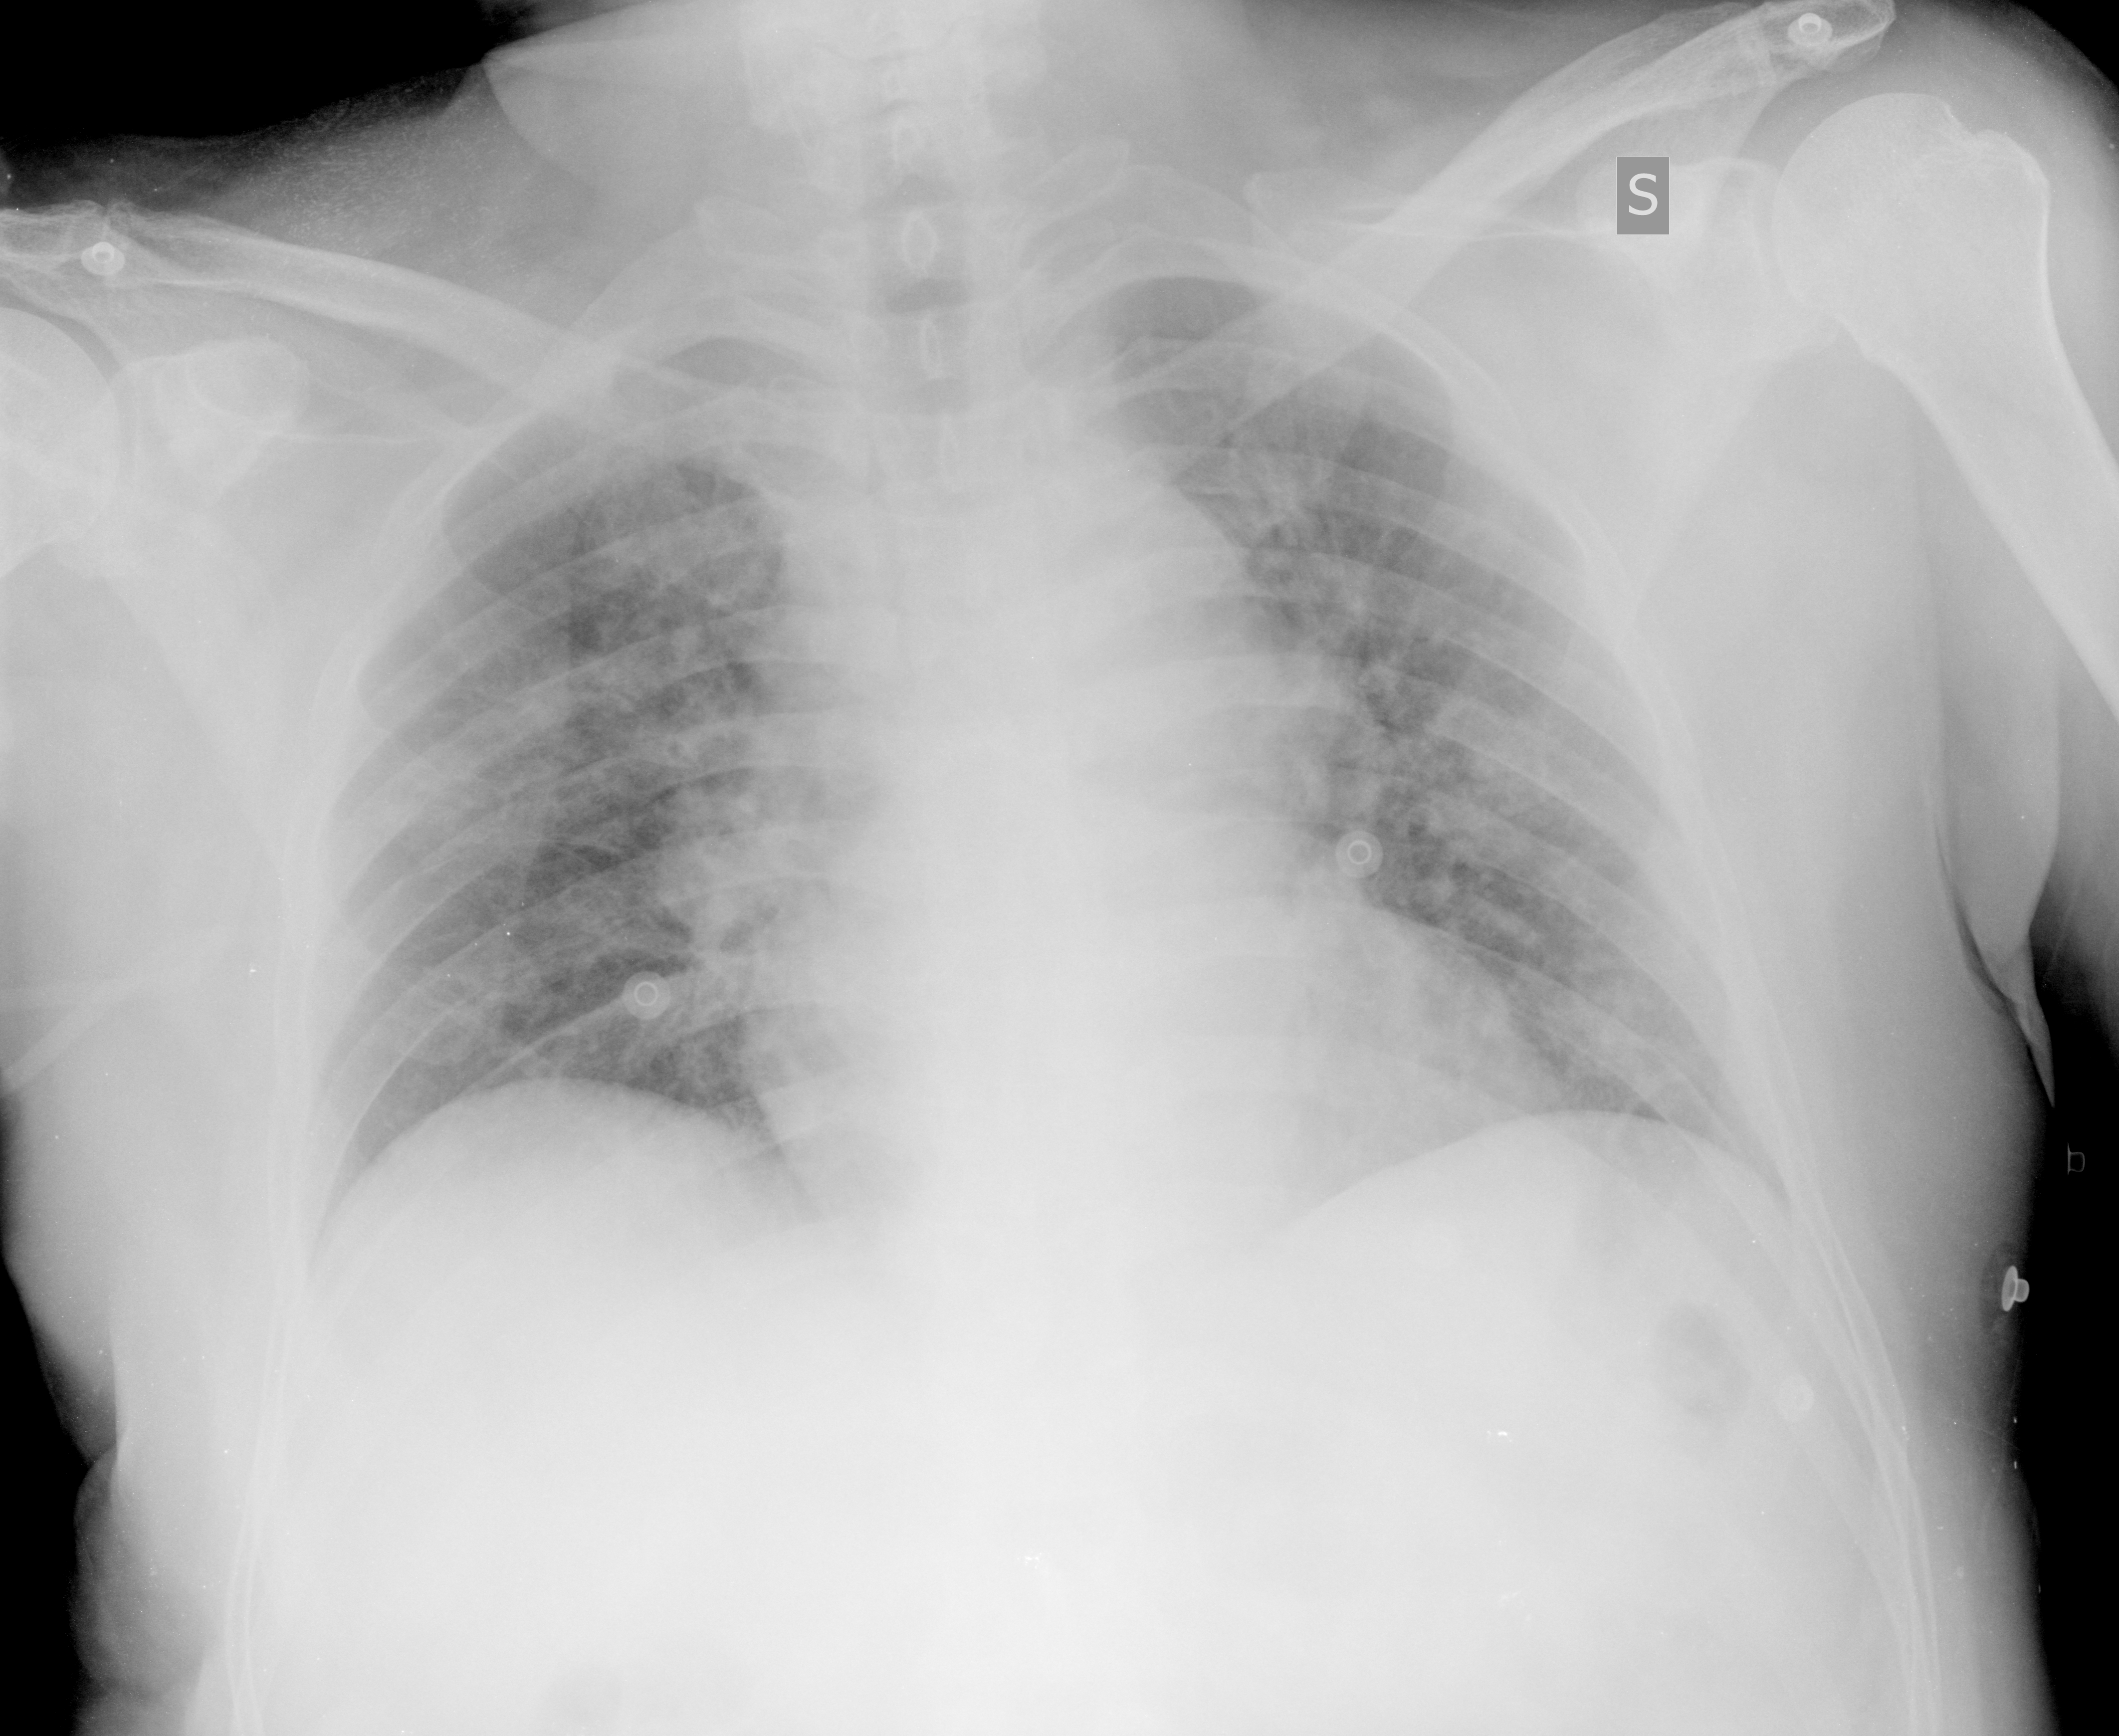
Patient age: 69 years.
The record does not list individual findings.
Study: chest radiograph
View: anteroposterior (AP)
Patient sex: male
SARS-CoV-2 swab result: negative (virus not detected)